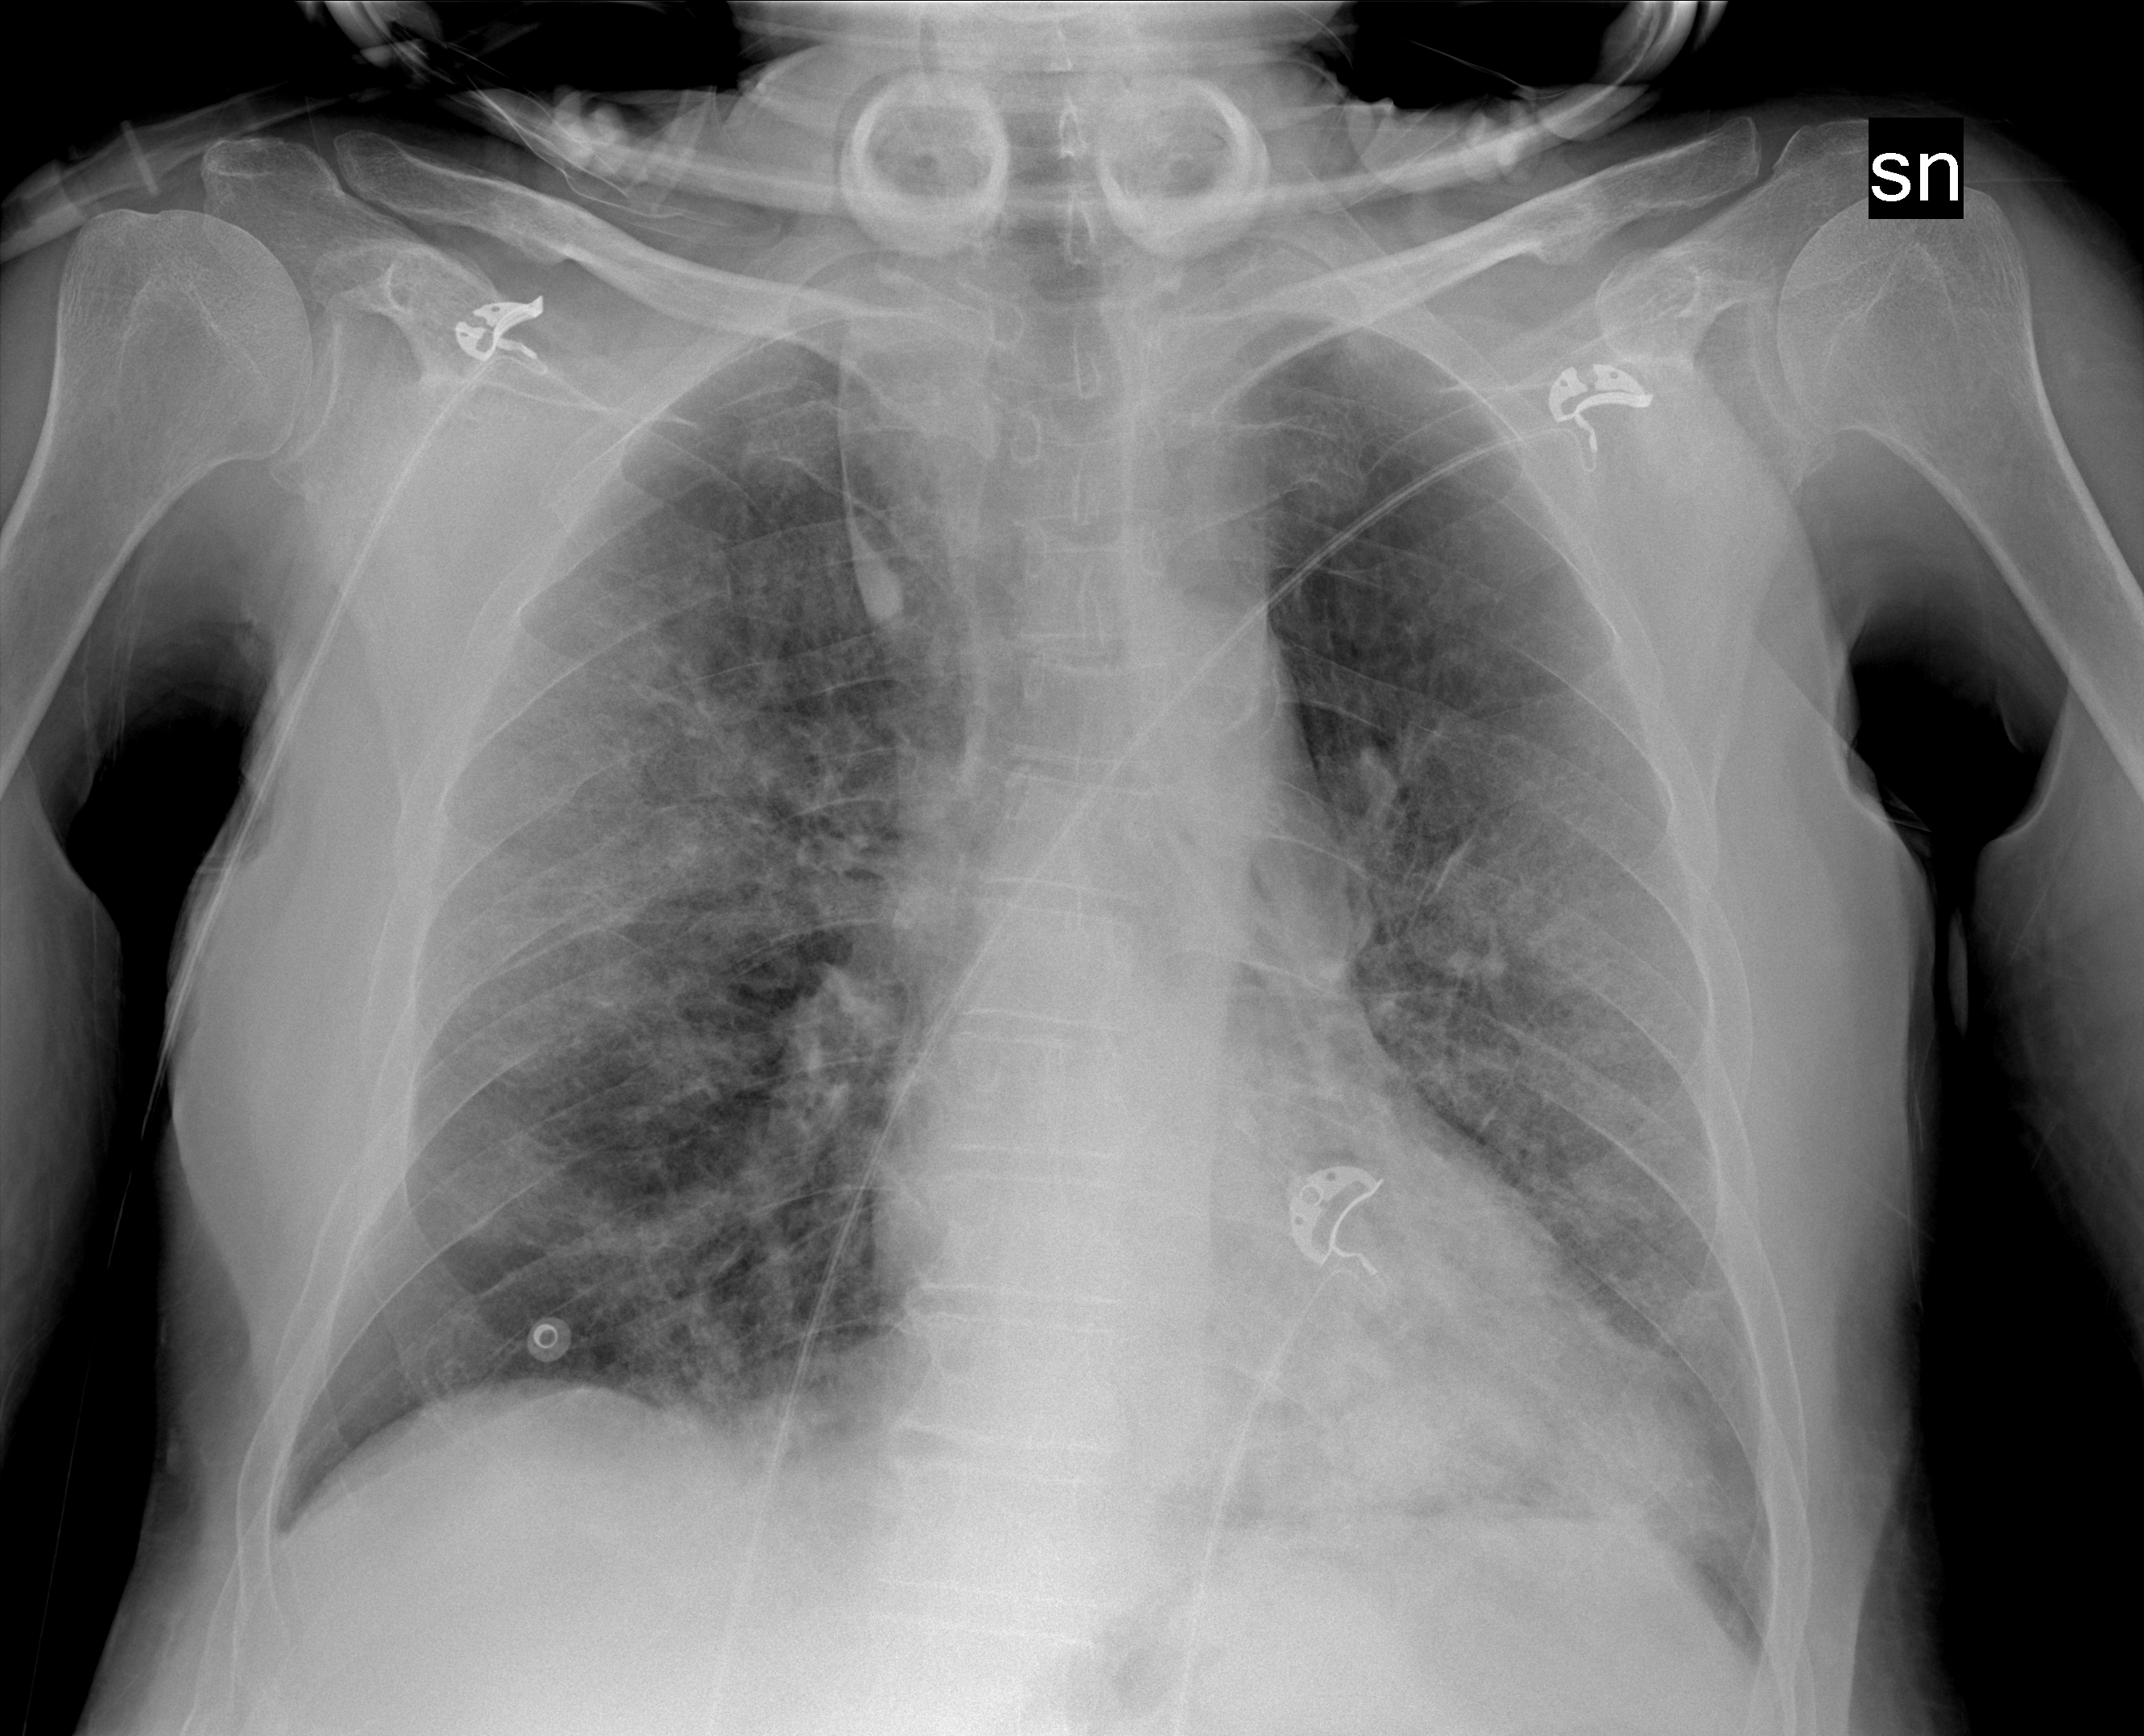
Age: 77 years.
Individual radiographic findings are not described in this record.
{"study": "chest X-ray", "view": "AP (anteroposterior)", "patient_sex": "male", "radiologist_label": "abnormal (finding recorded)", "sars_cov_2_swab": "positive (virus detected)"}